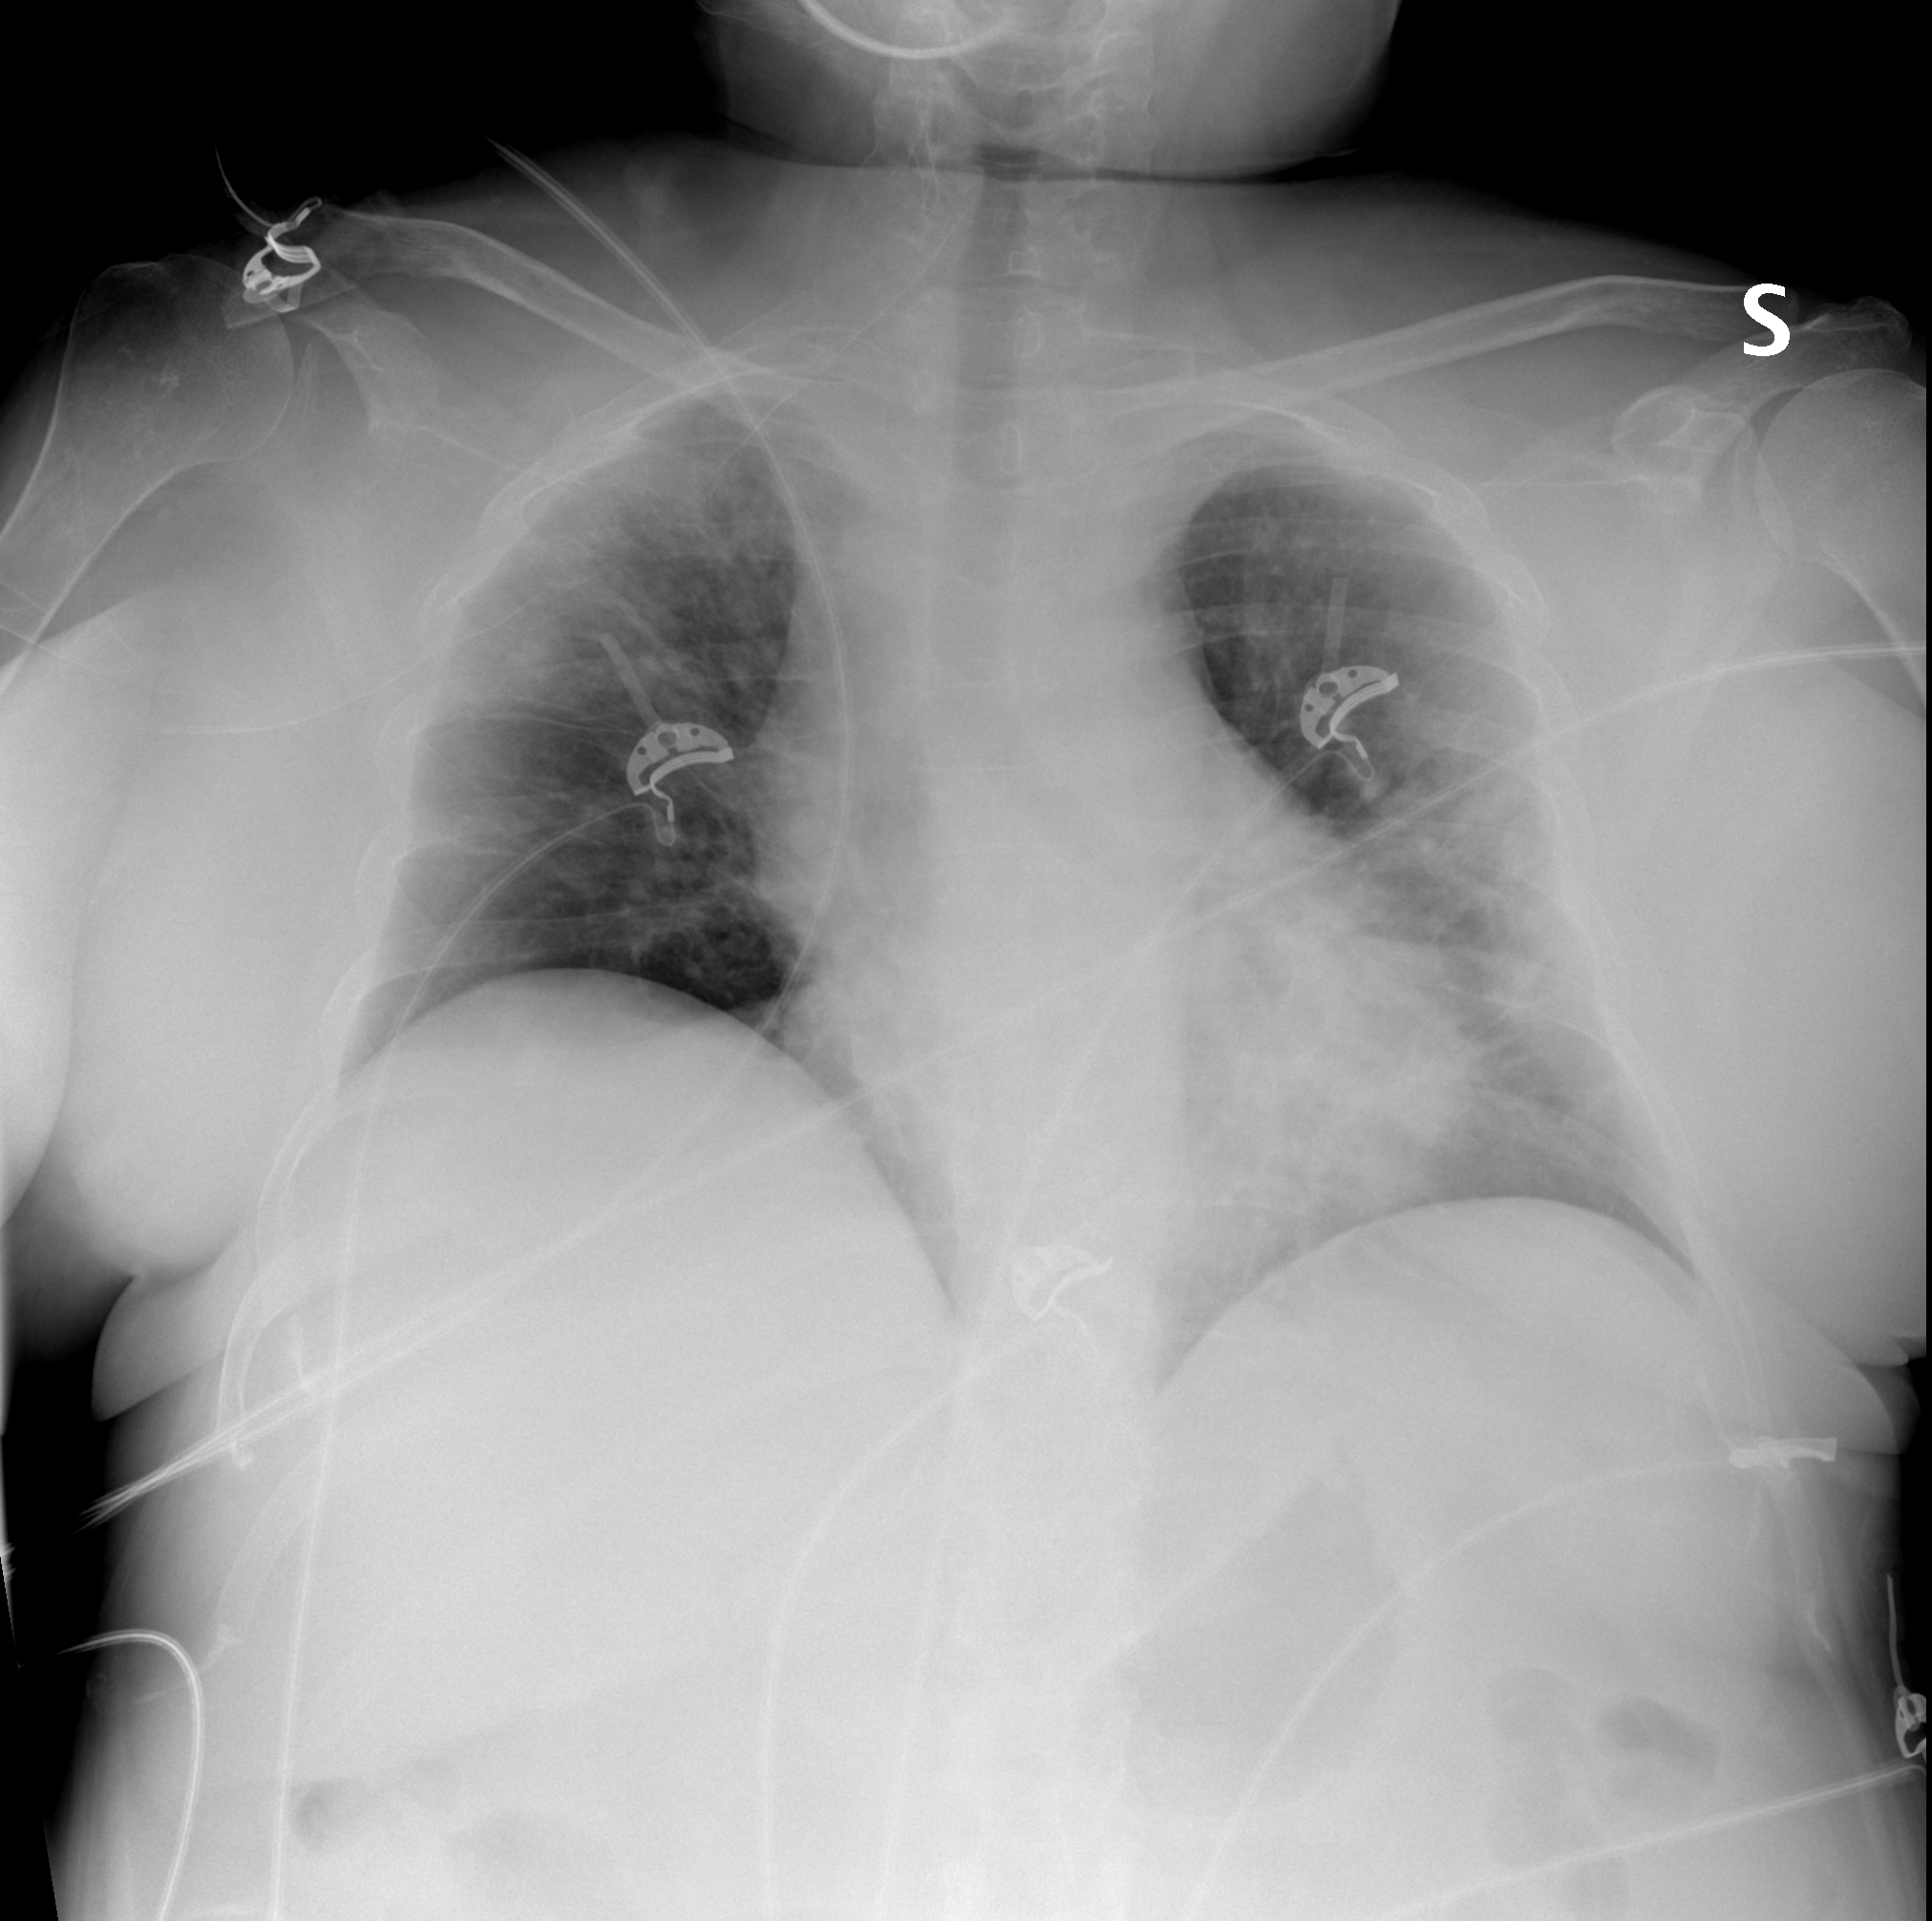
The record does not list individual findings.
Examination: chest radiograph, single AP view.
COVID-19 swab result:
Positive (virus detected).